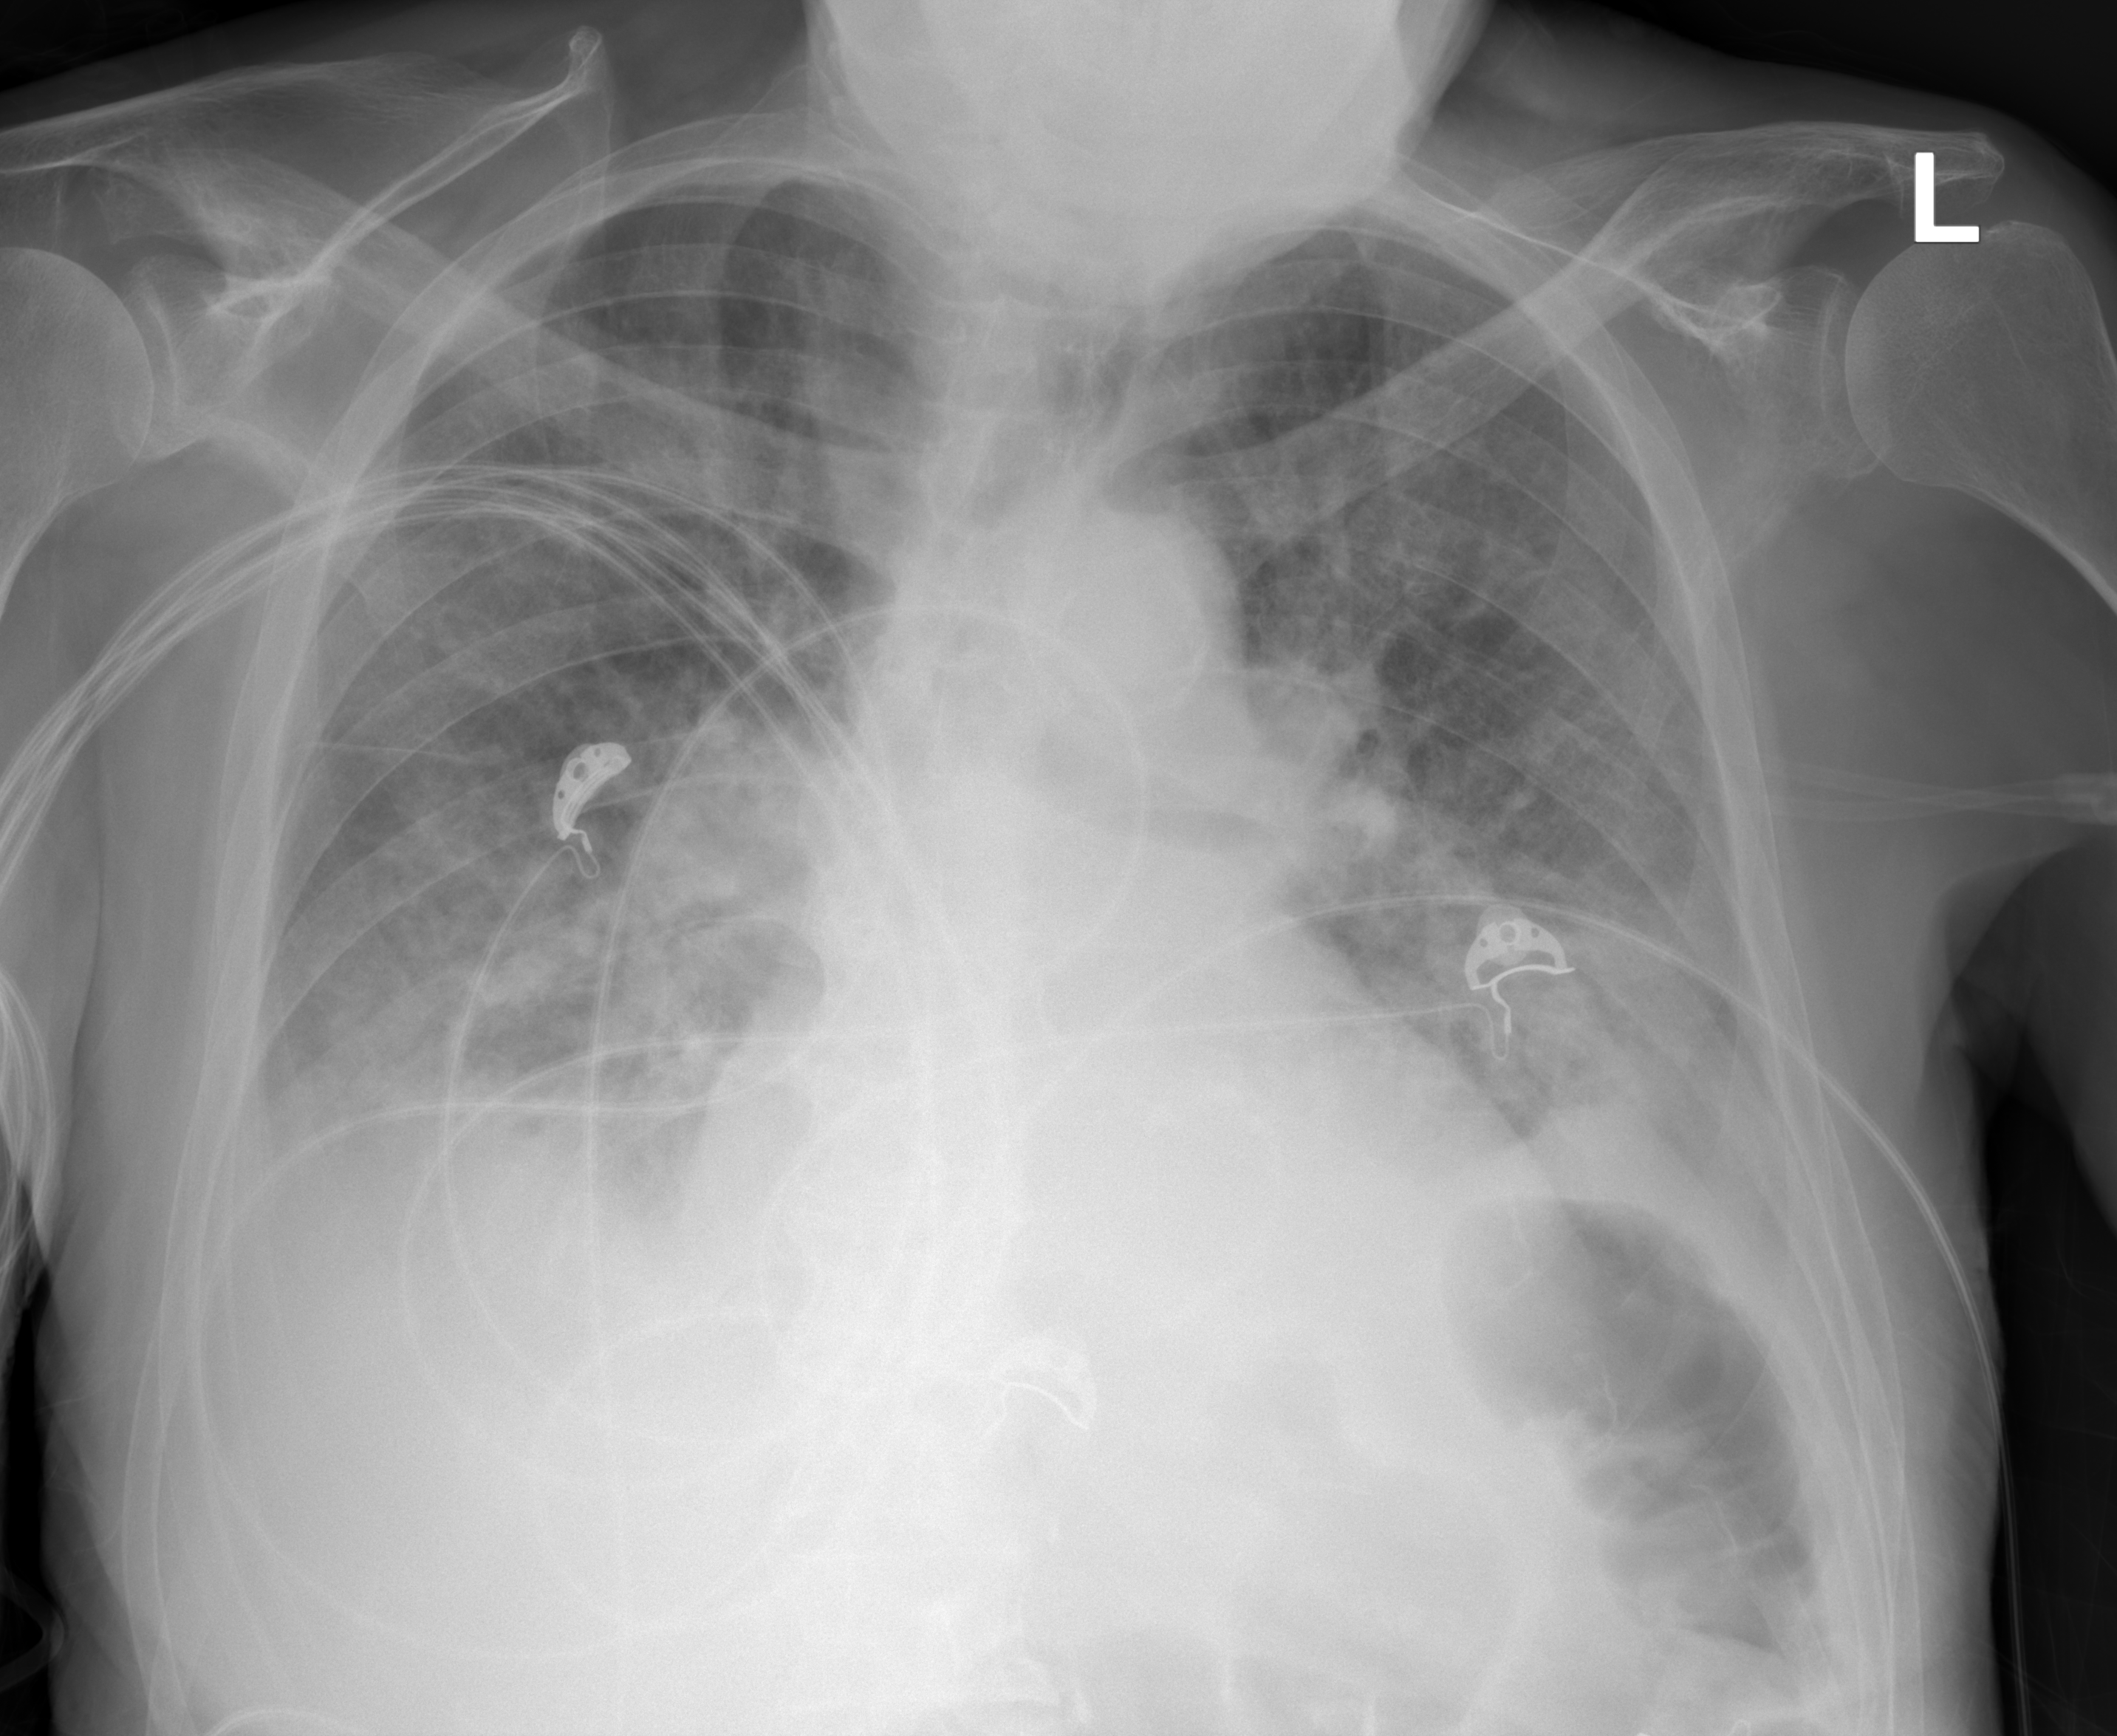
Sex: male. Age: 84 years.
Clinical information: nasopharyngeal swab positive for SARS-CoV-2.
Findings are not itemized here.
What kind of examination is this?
Chest radiograph, anteroposterior (AP) view.
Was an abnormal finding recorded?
Yes. The examination was classed as showing a radiological finding.